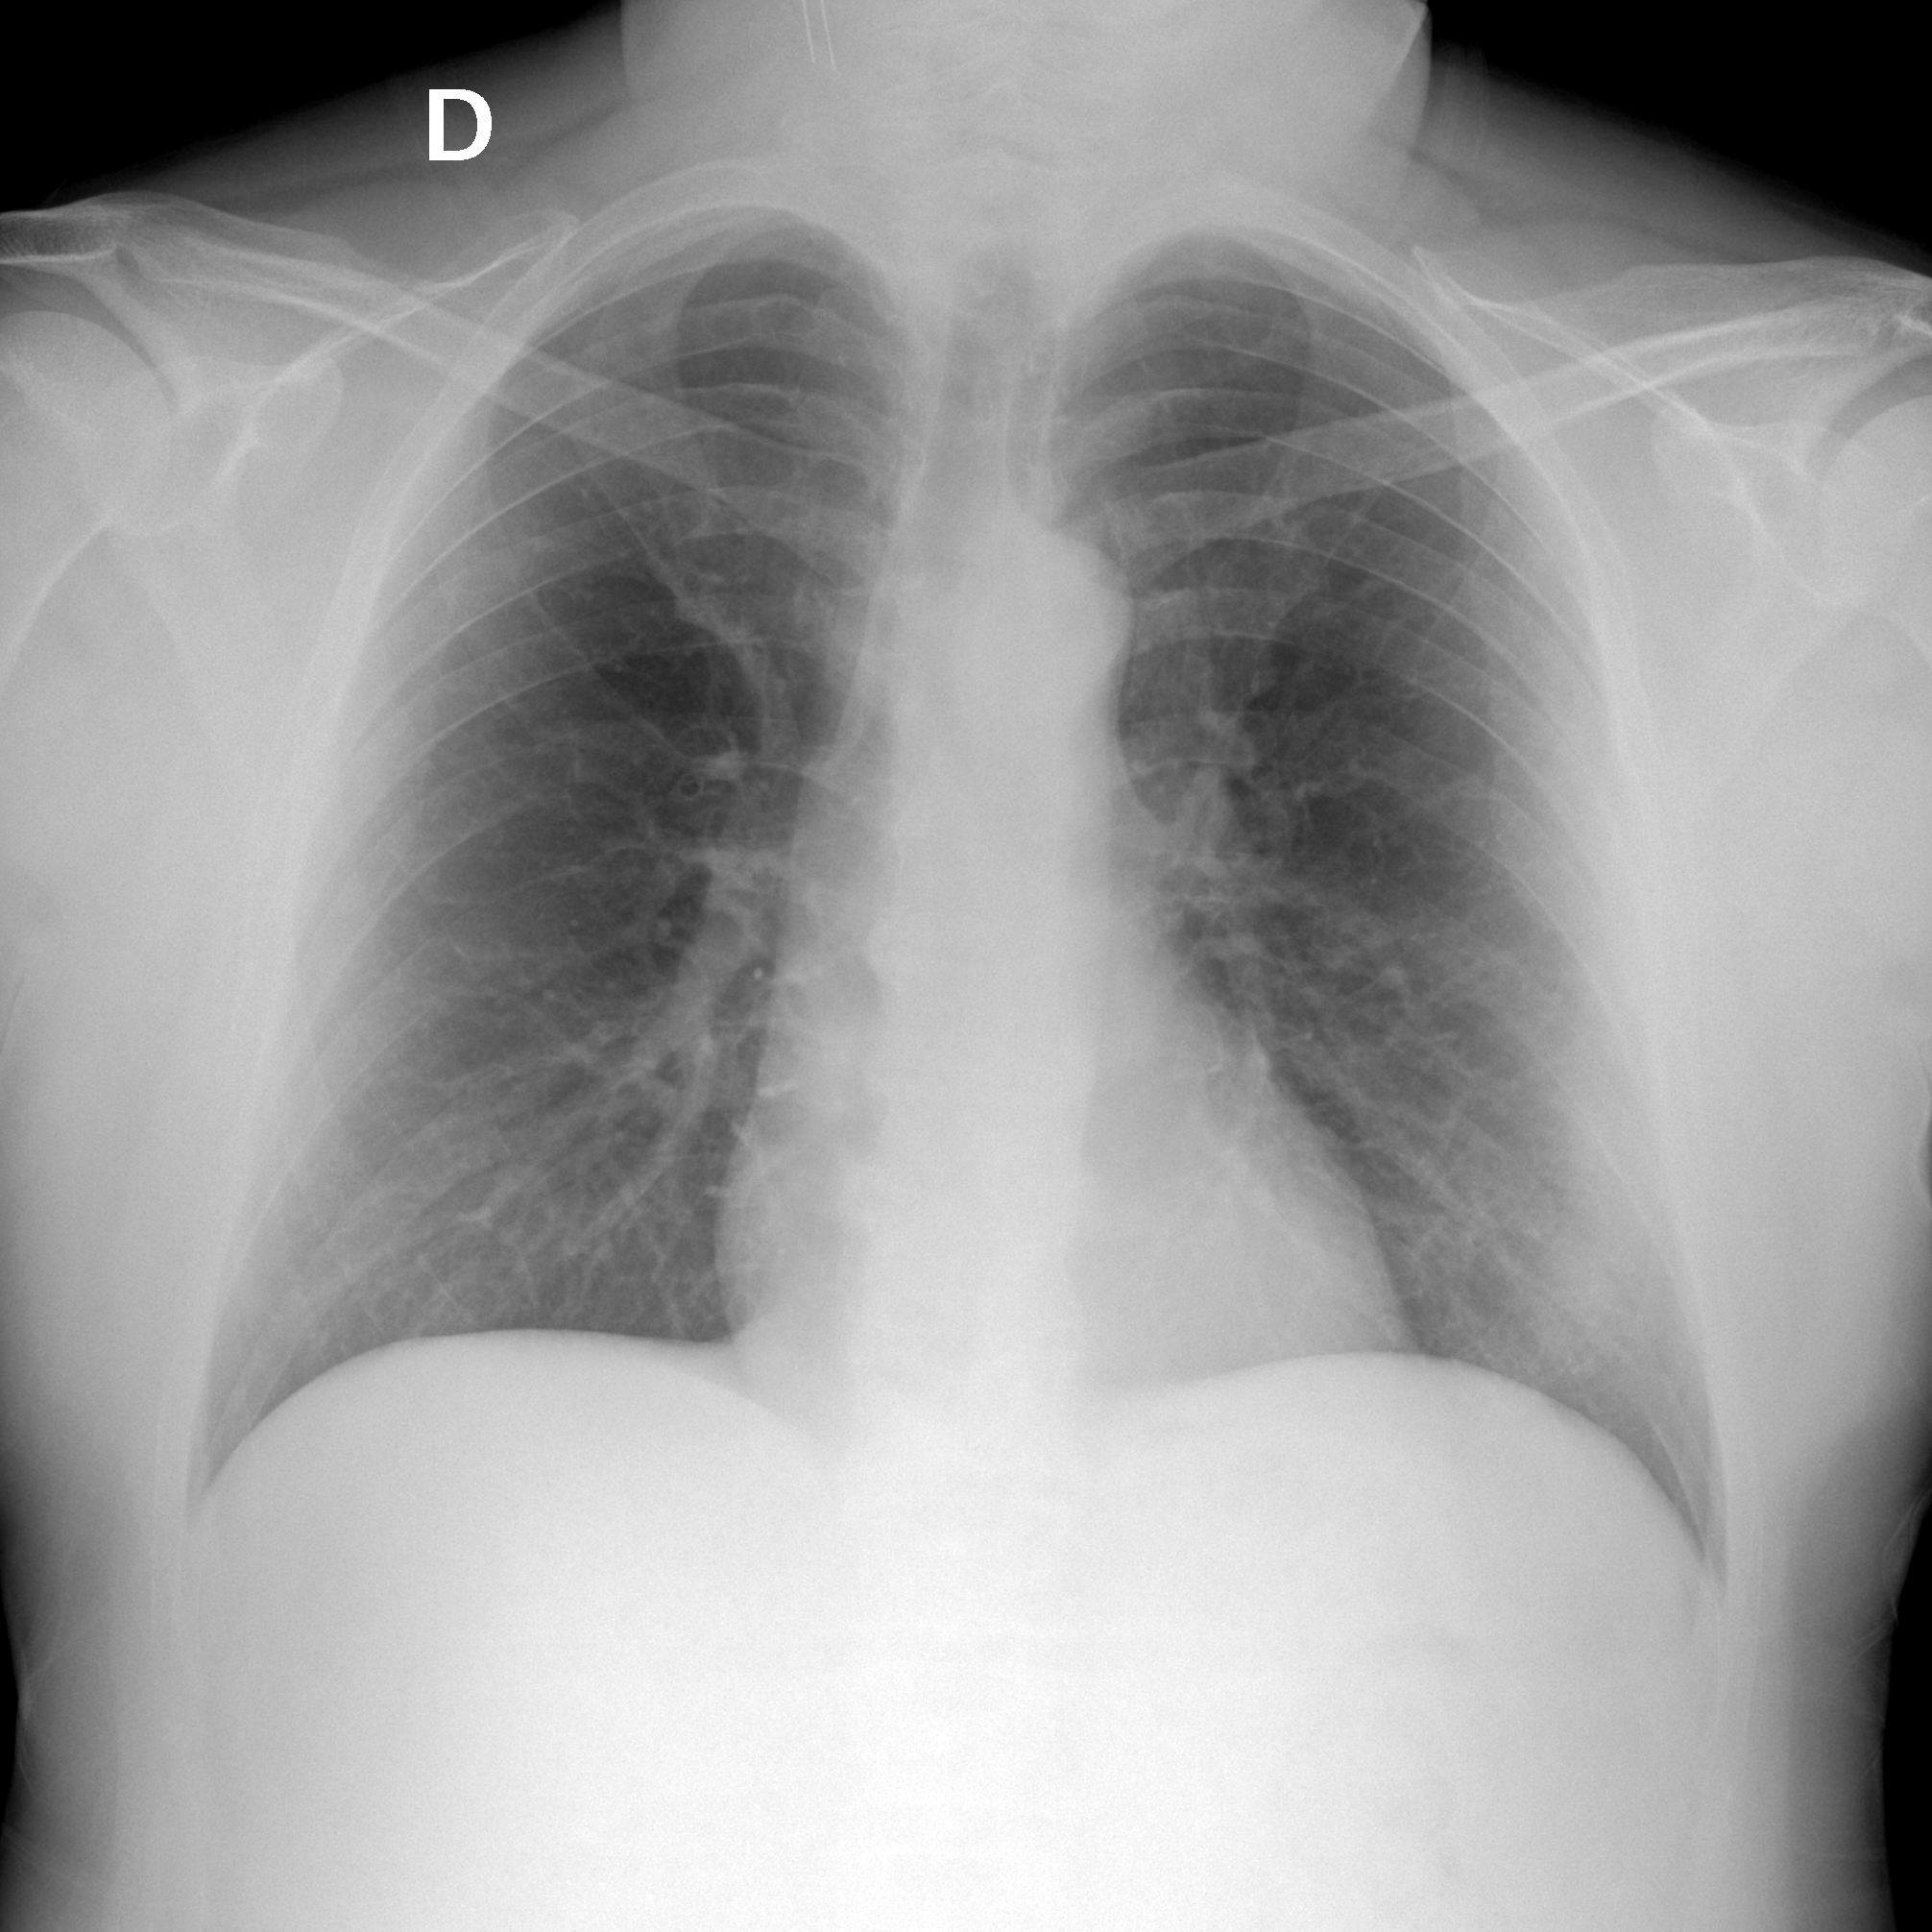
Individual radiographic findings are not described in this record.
Plain film of the chest.
SARS-CoV-2 swab:
Positive (virus detected).